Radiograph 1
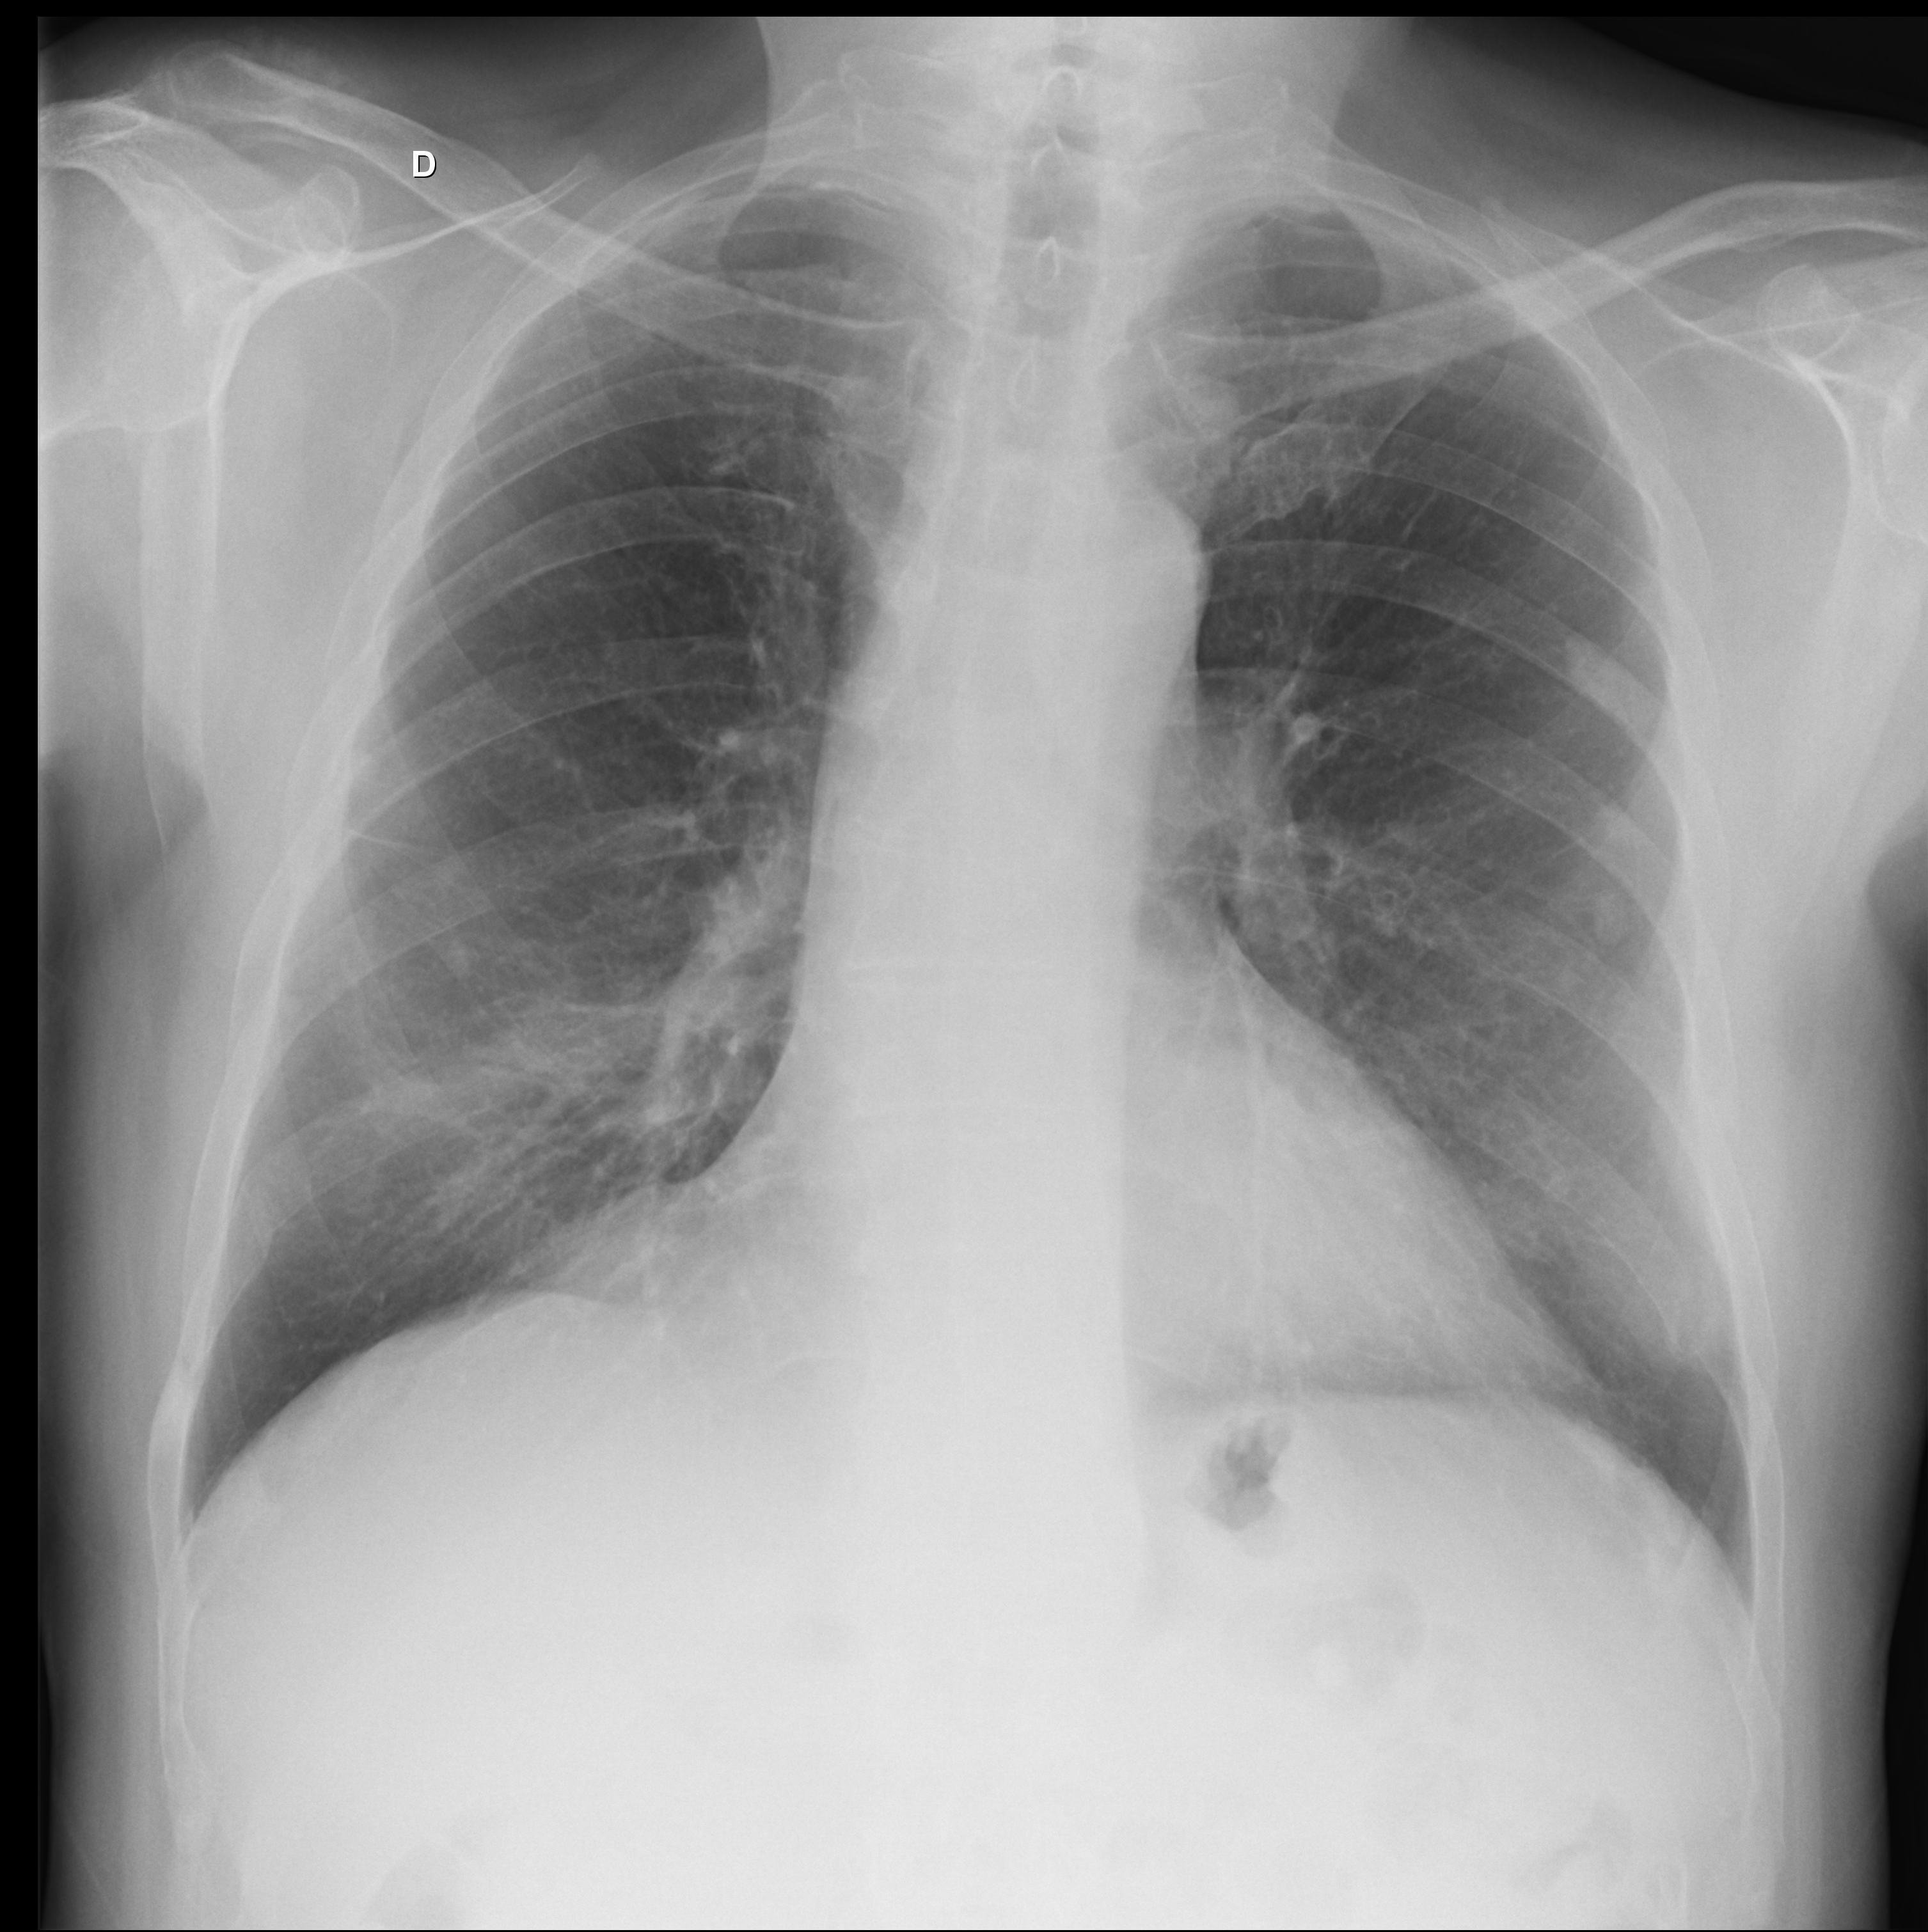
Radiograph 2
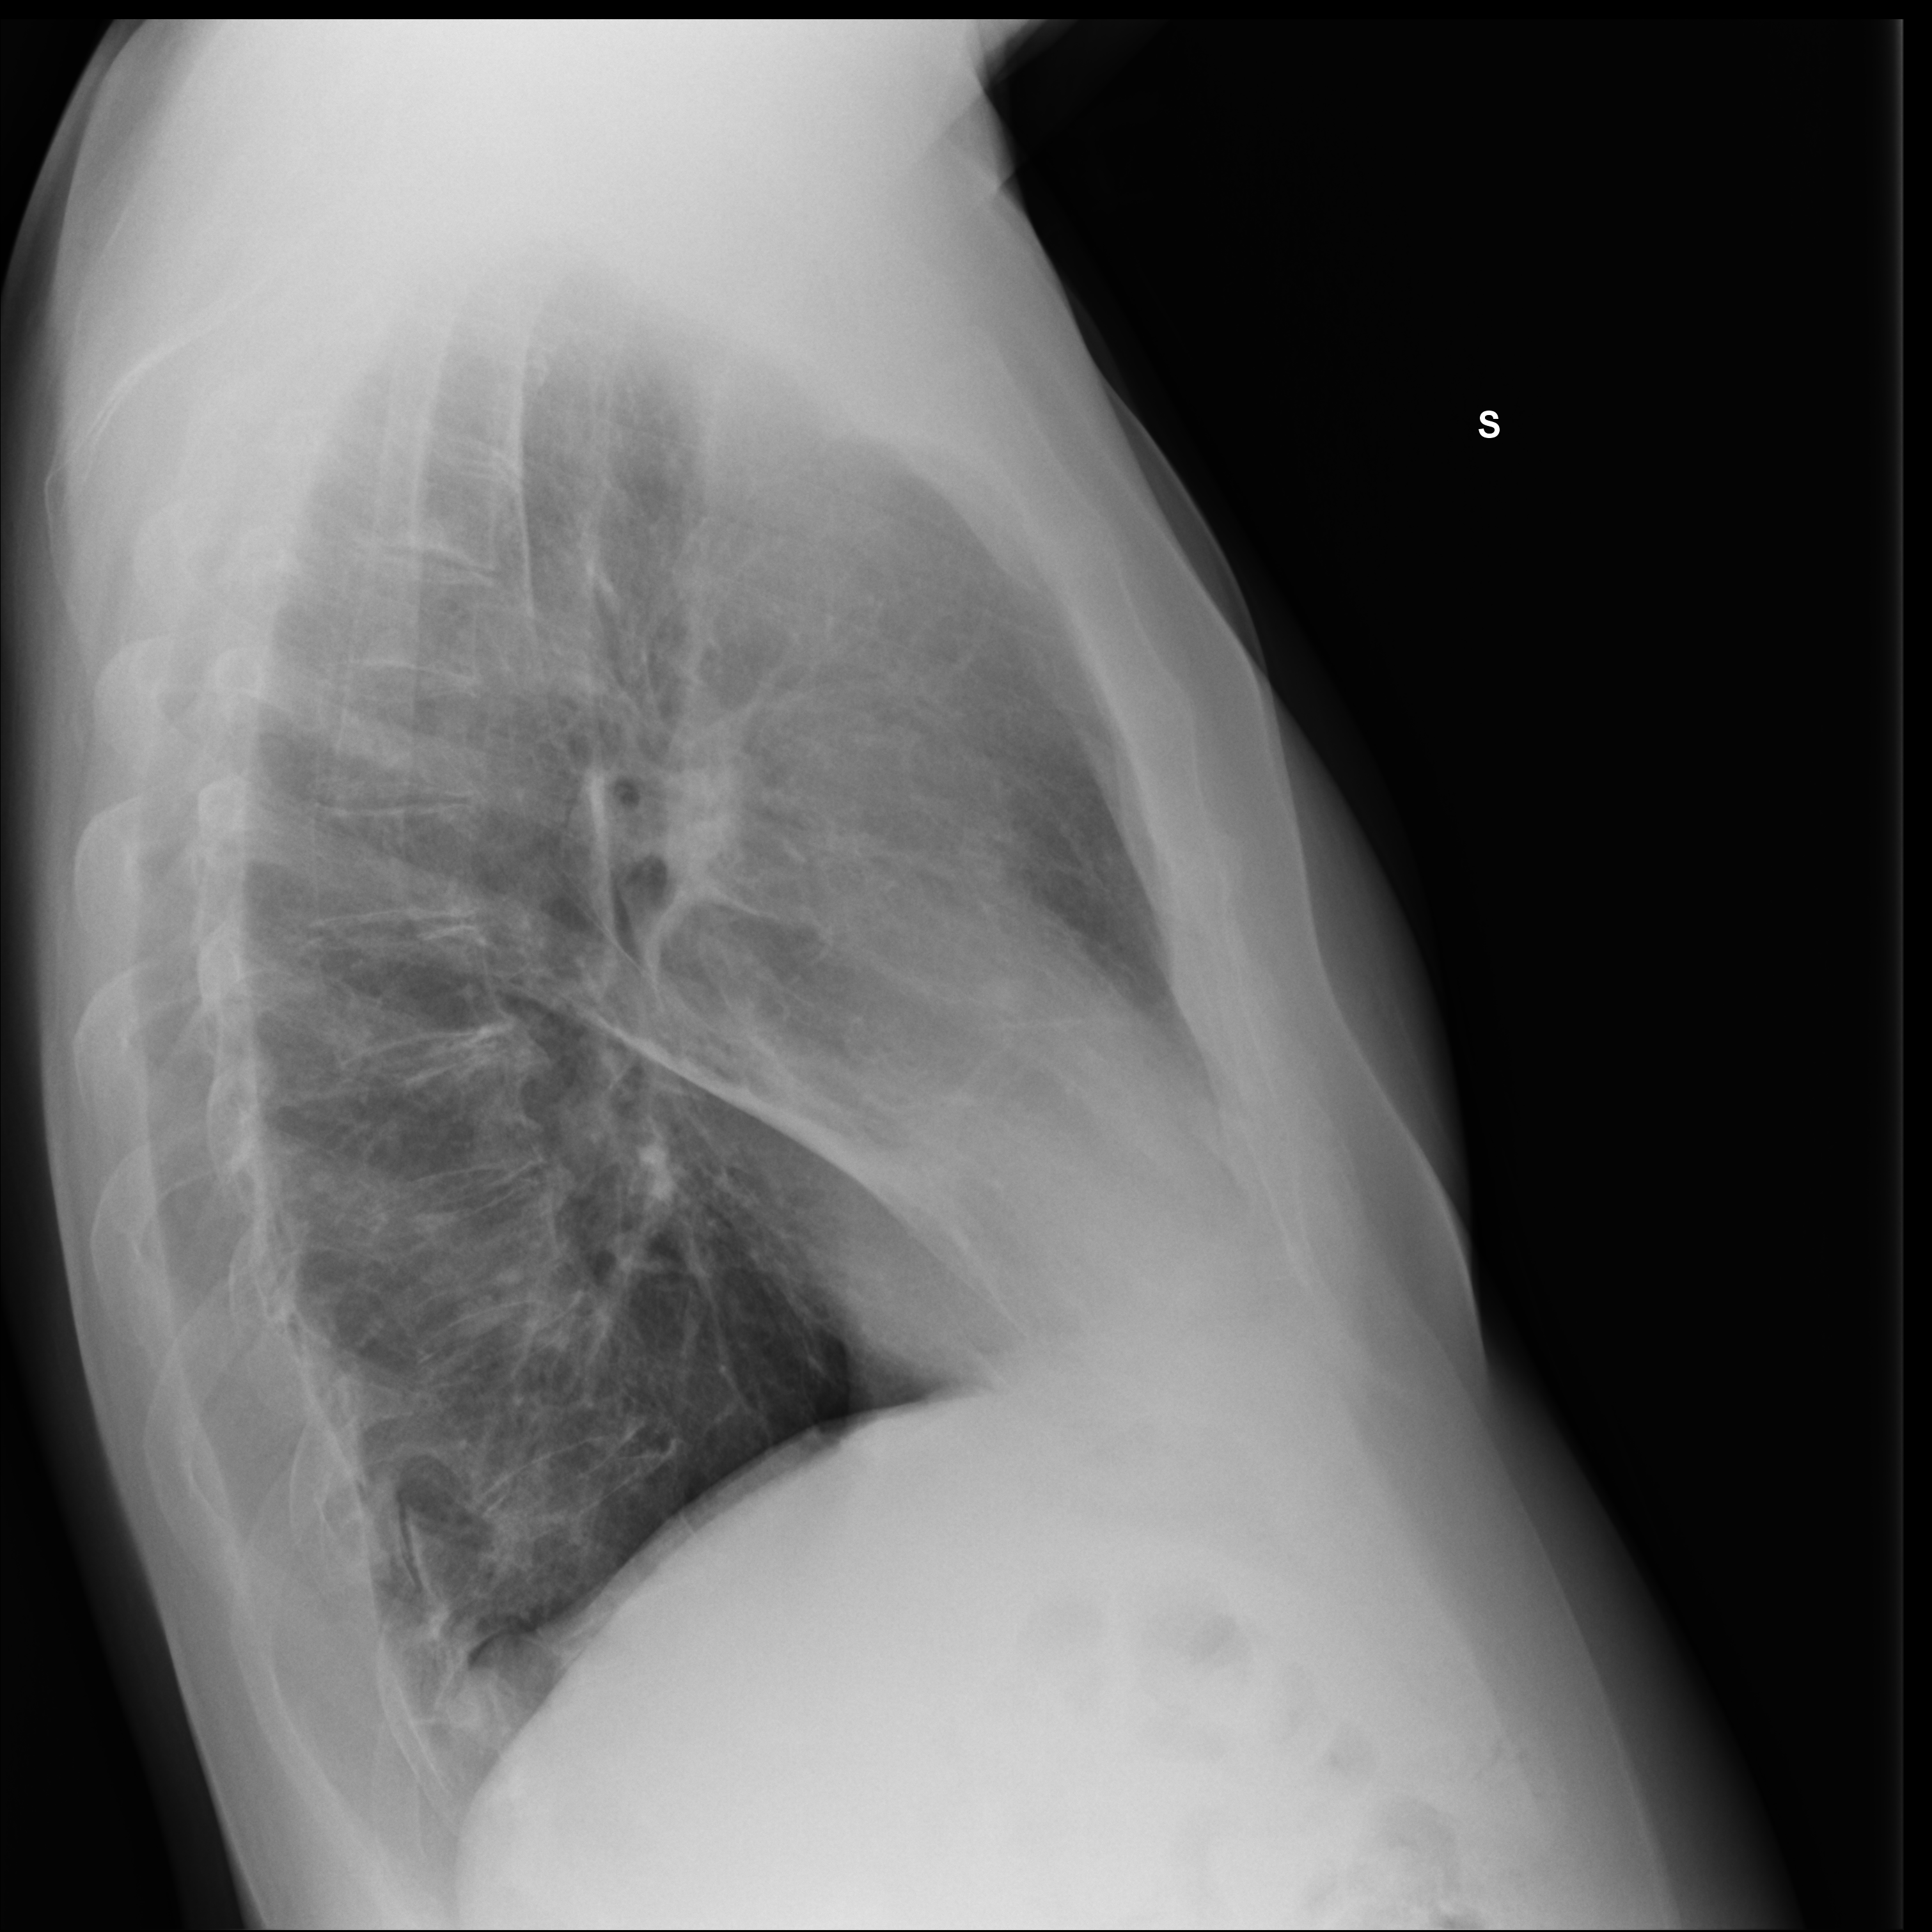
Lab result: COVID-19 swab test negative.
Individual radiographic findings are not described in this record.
Two chest films of the same patient: PA (Radiograph 1), lateral (Radiograph 2).
At least one radiological finding was recorded.